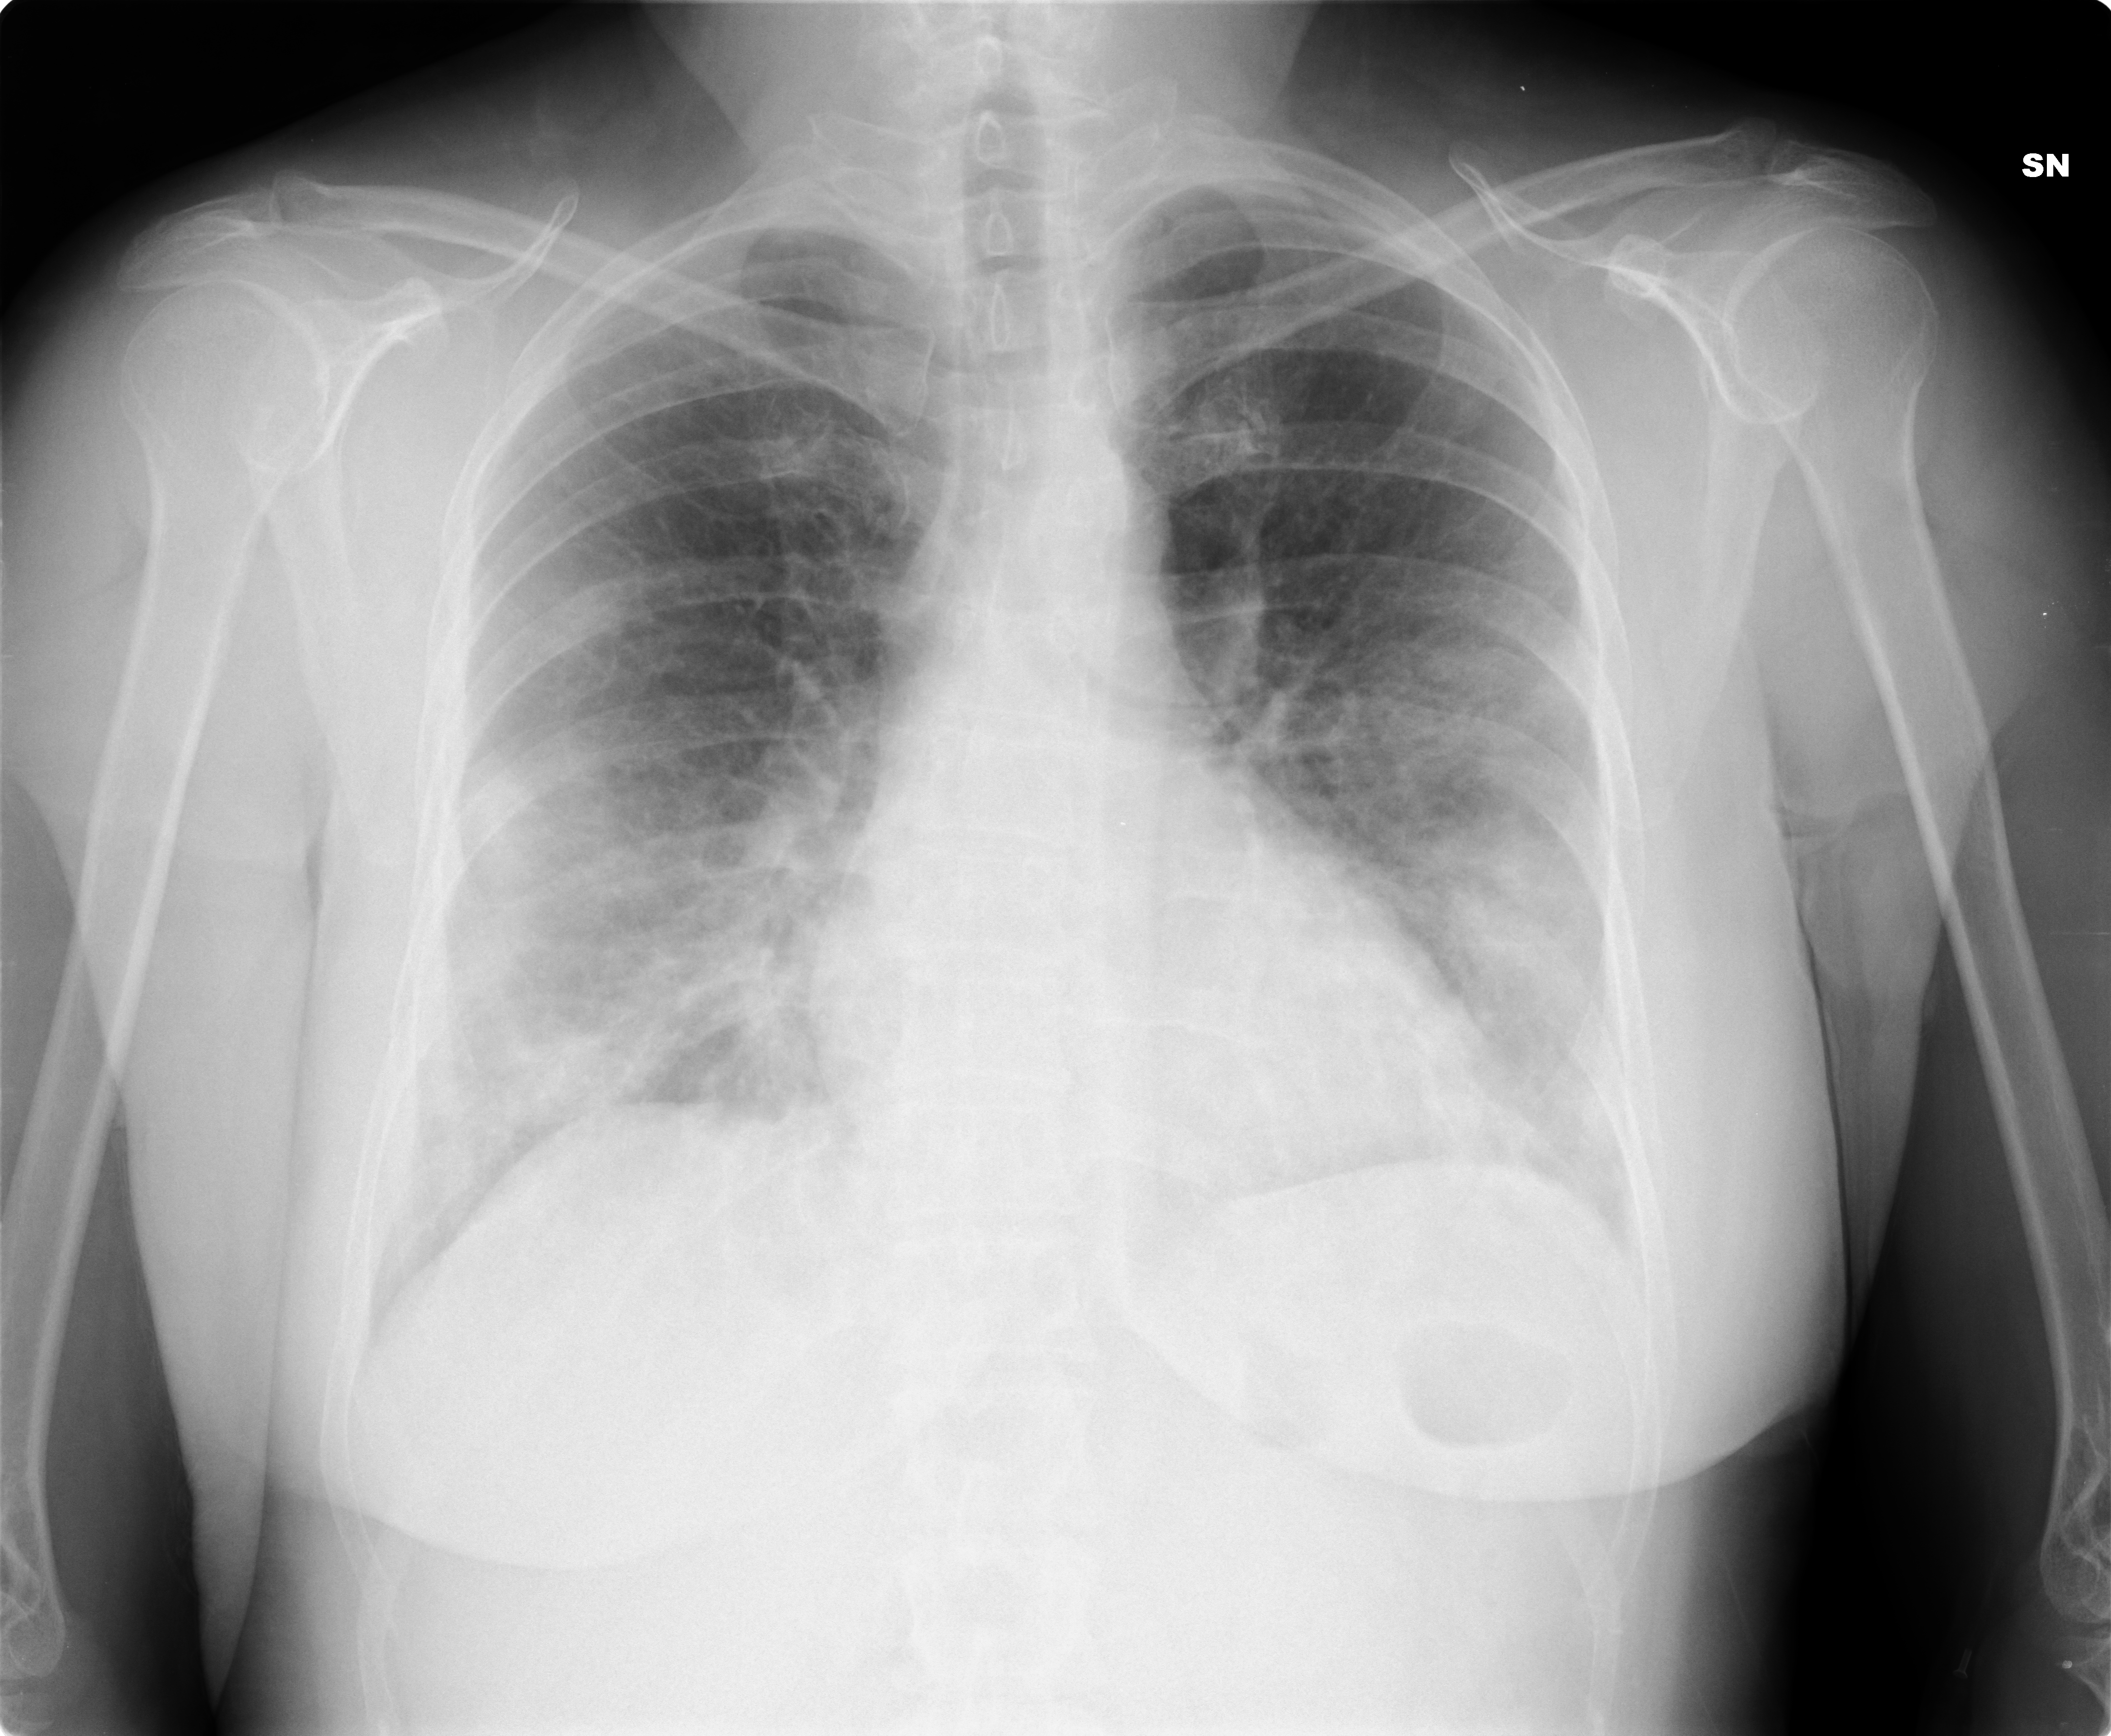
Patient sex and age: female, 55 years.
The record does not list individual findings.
Chest X-ray (CXR).
Radiologists recorded an abnormal finding.
A nasopharyngeal swab confirmed SARS-CoV-2 infection in this patient.